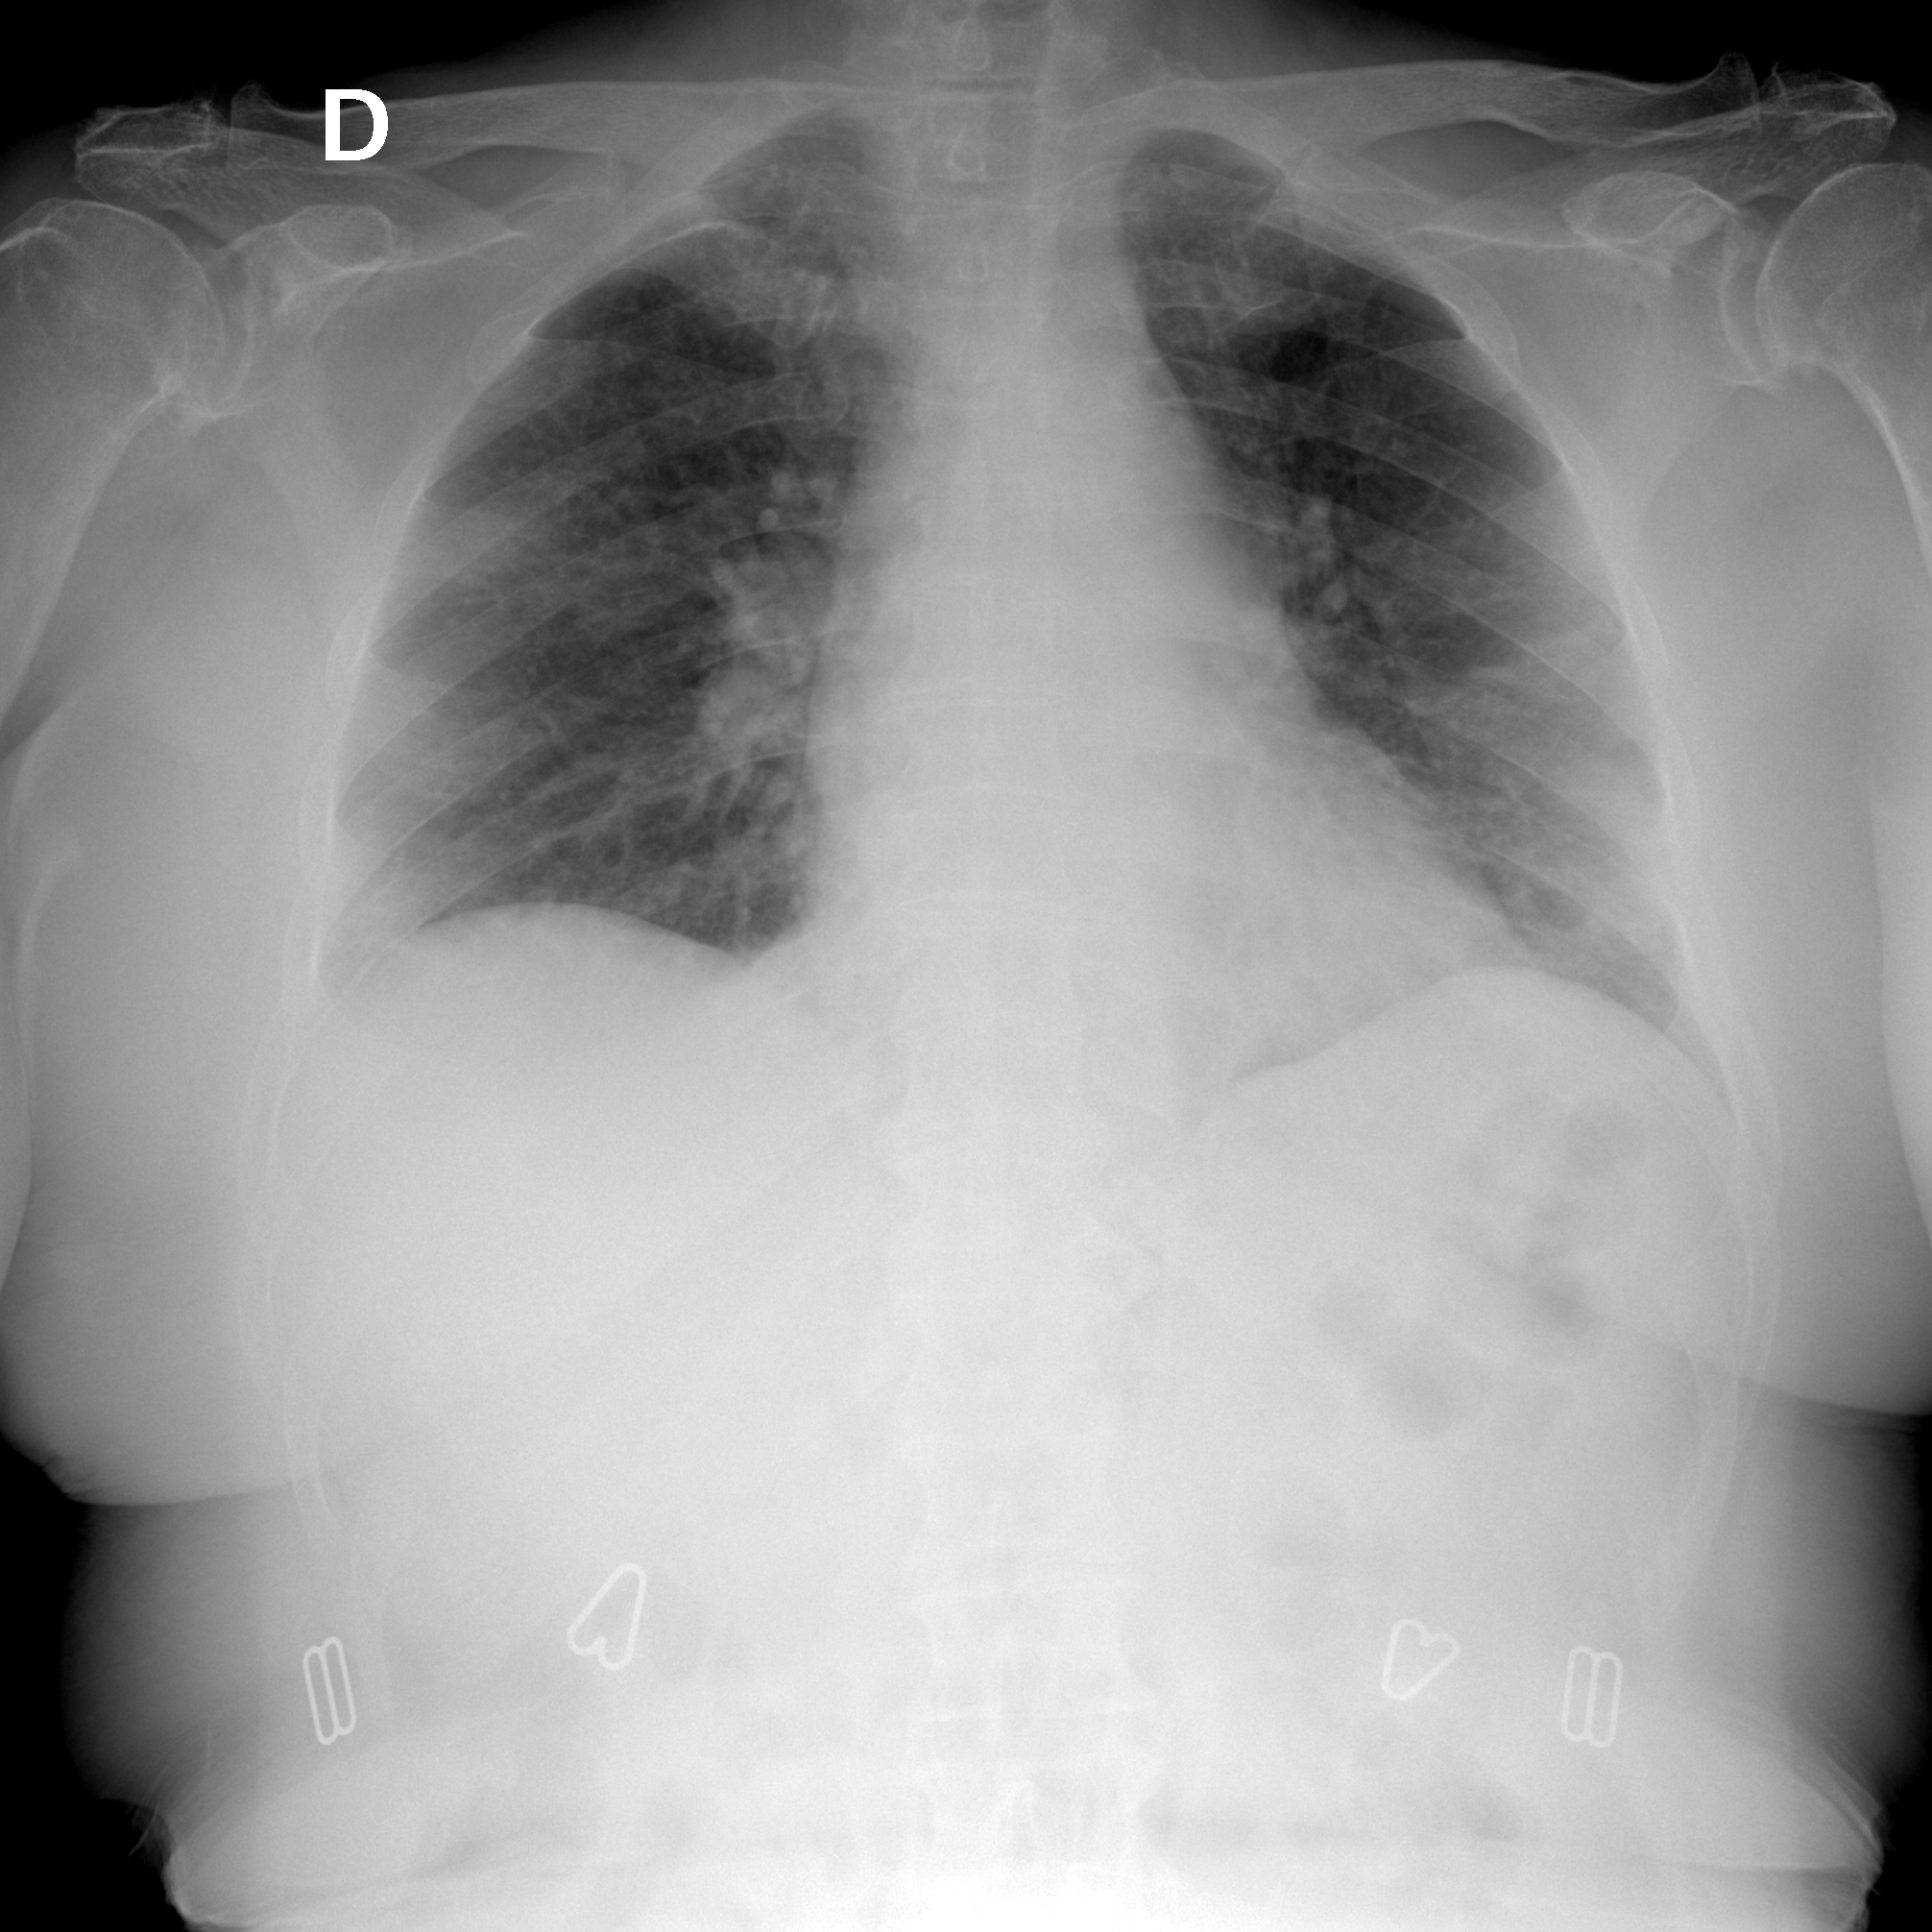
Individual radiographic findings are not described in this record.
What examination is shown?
Chest radiograph, anteroposterior (AP) view.
Laboratory testing of a nasopharyngeal swab was positive for SARS-CoV-2.